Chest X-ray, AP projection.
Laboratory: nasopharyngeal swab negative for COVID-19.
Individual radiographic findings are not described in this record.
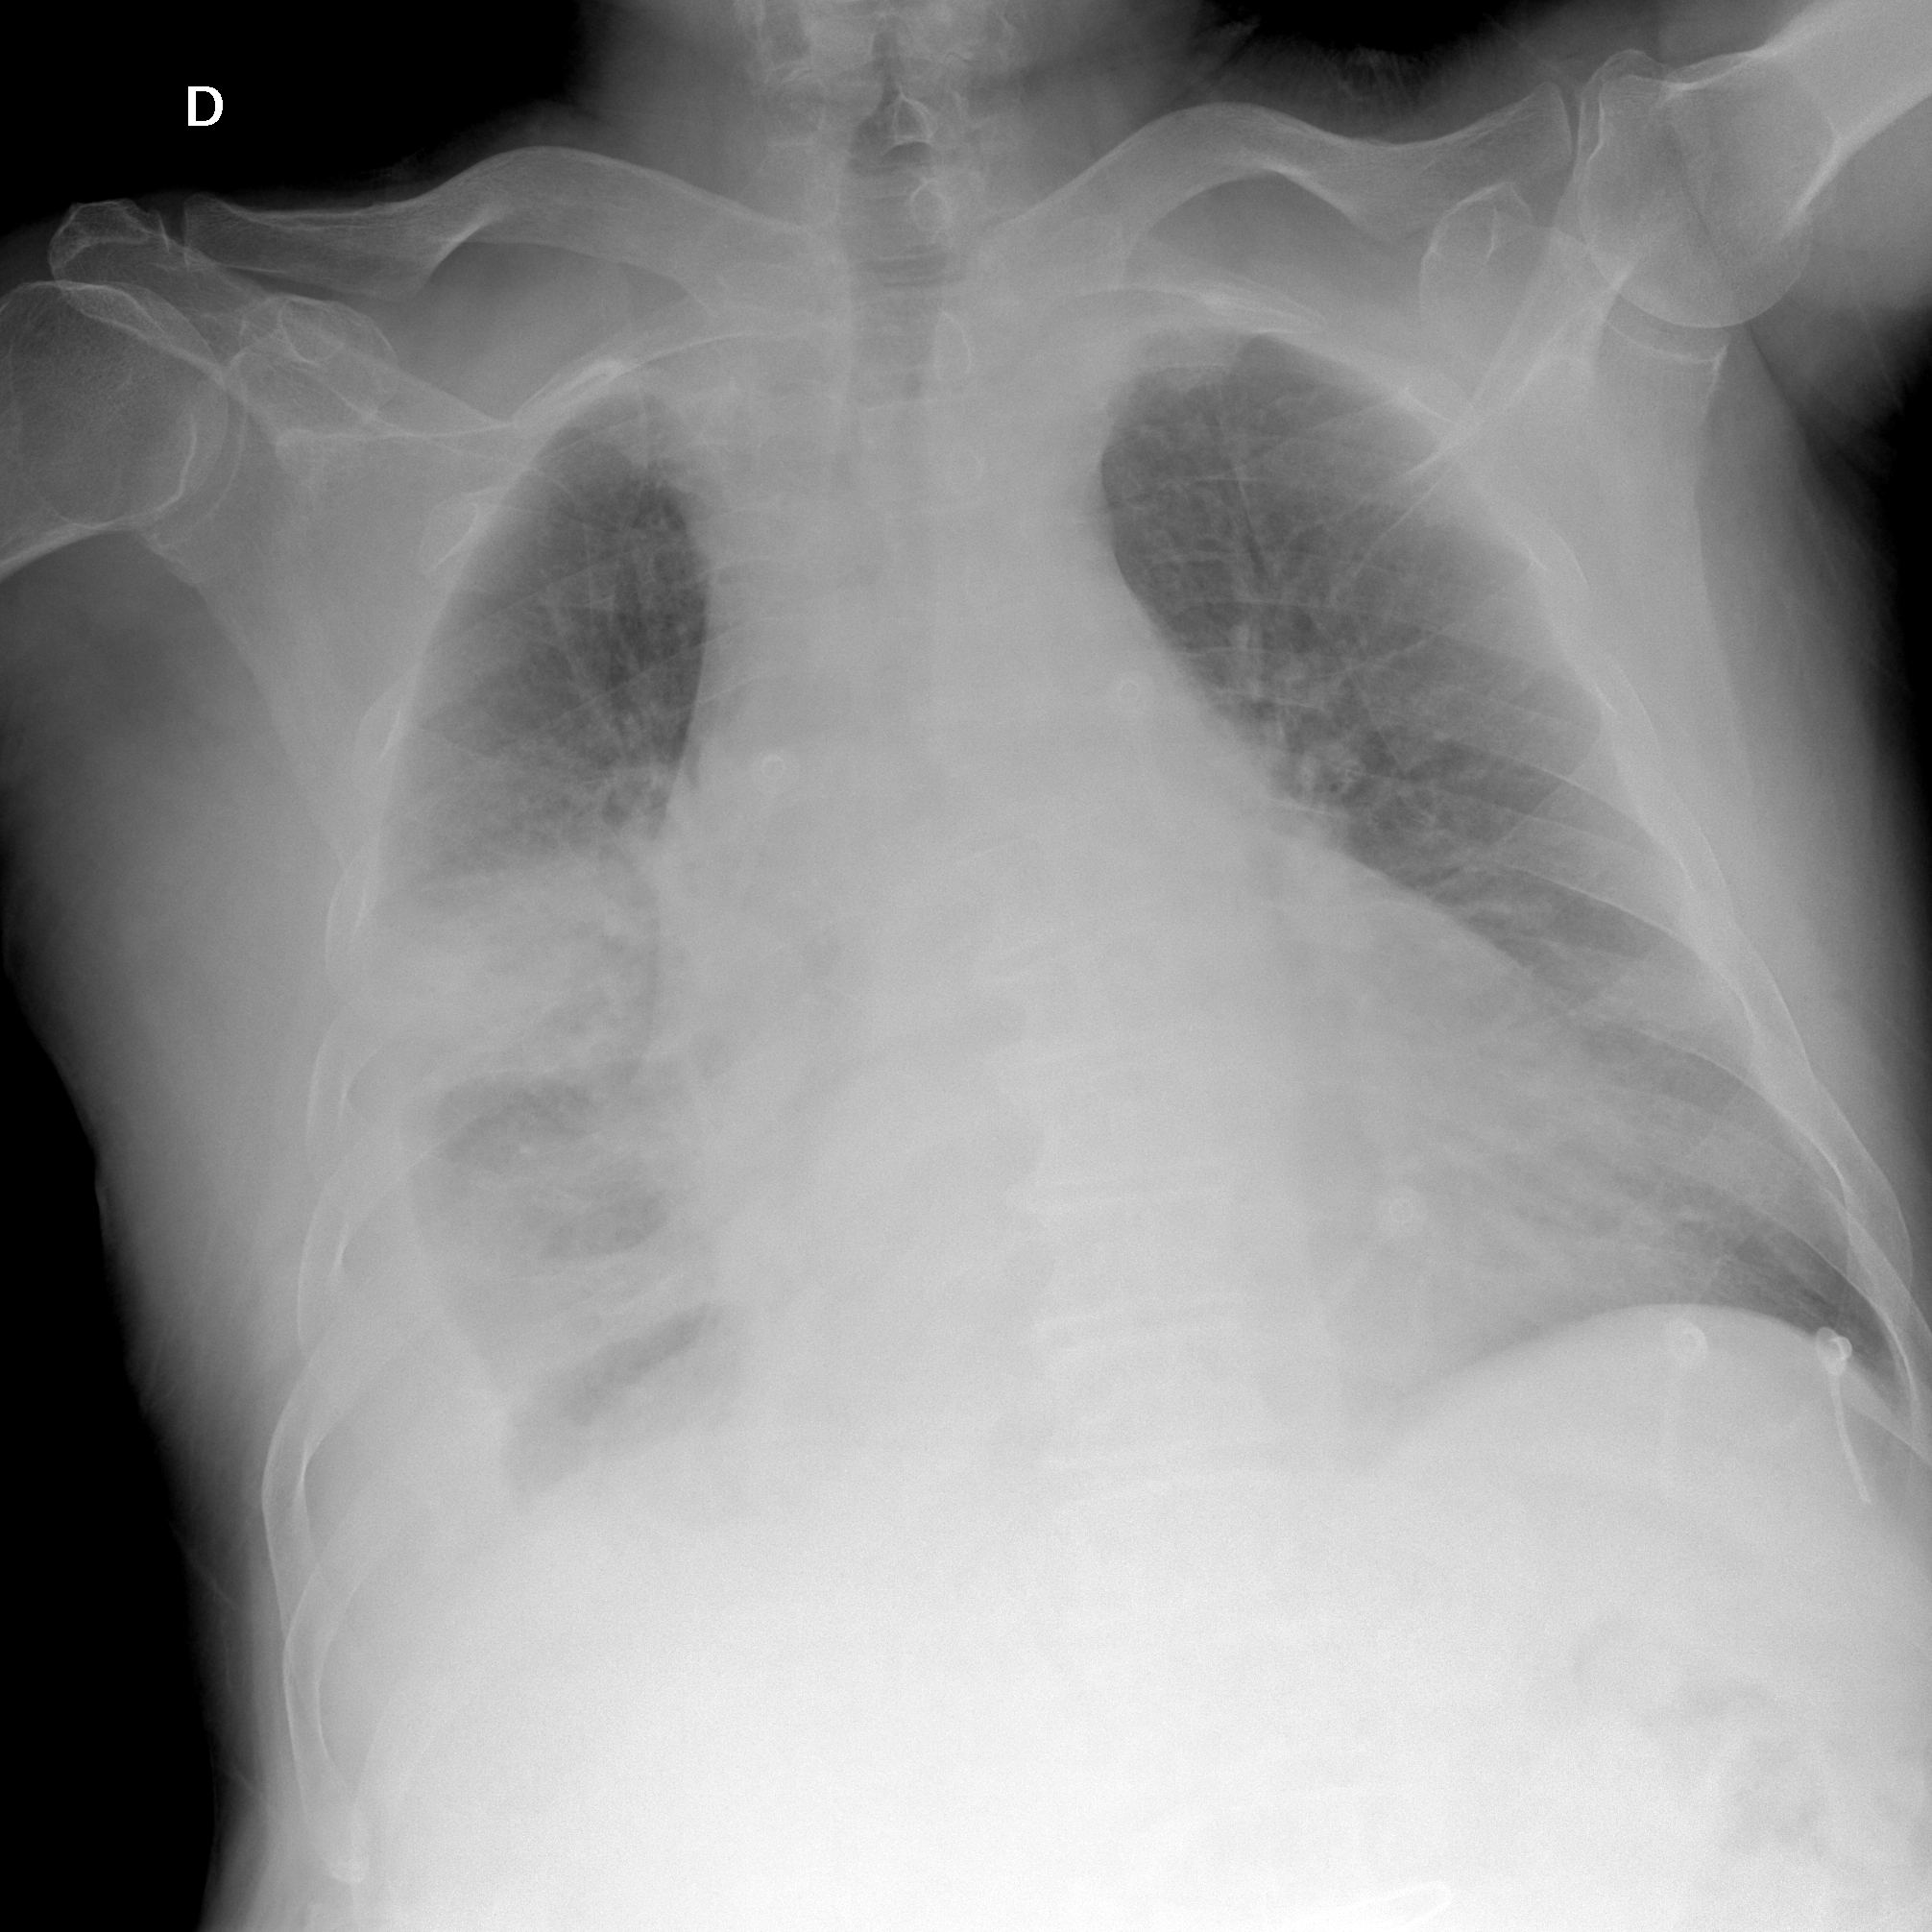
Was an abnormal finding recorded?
Yes. The examination was classed as showing a radiological finding.